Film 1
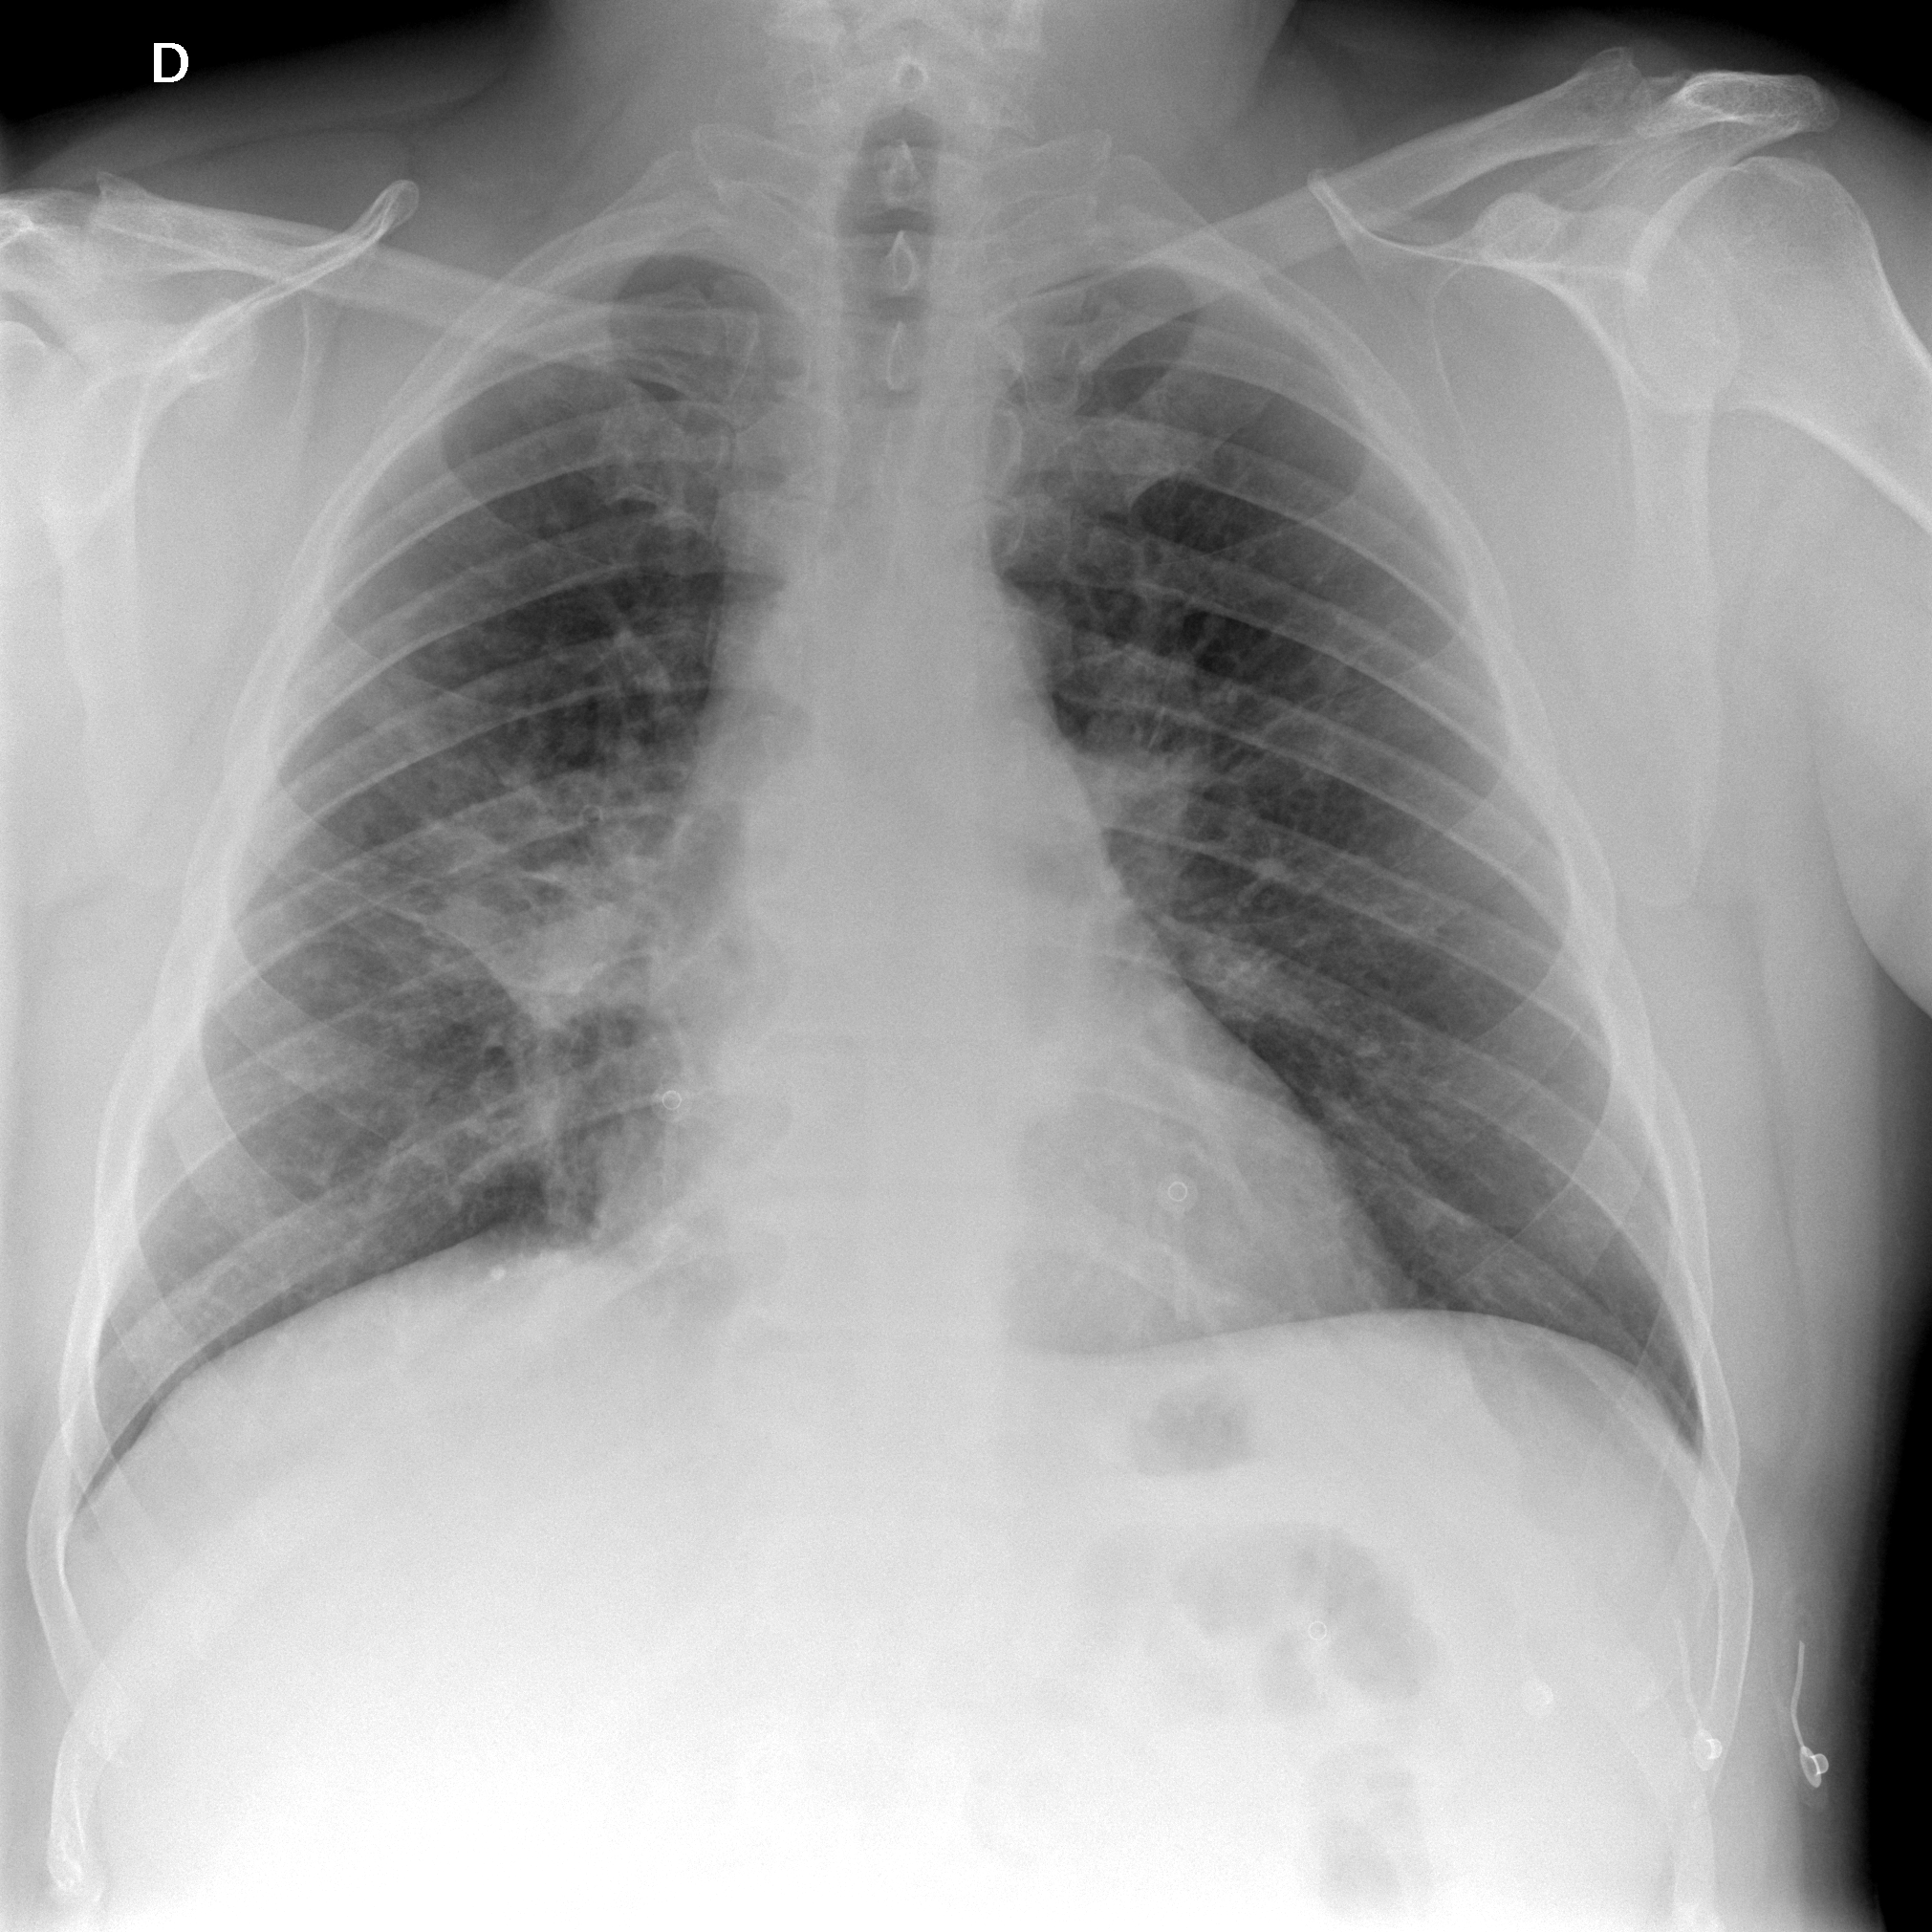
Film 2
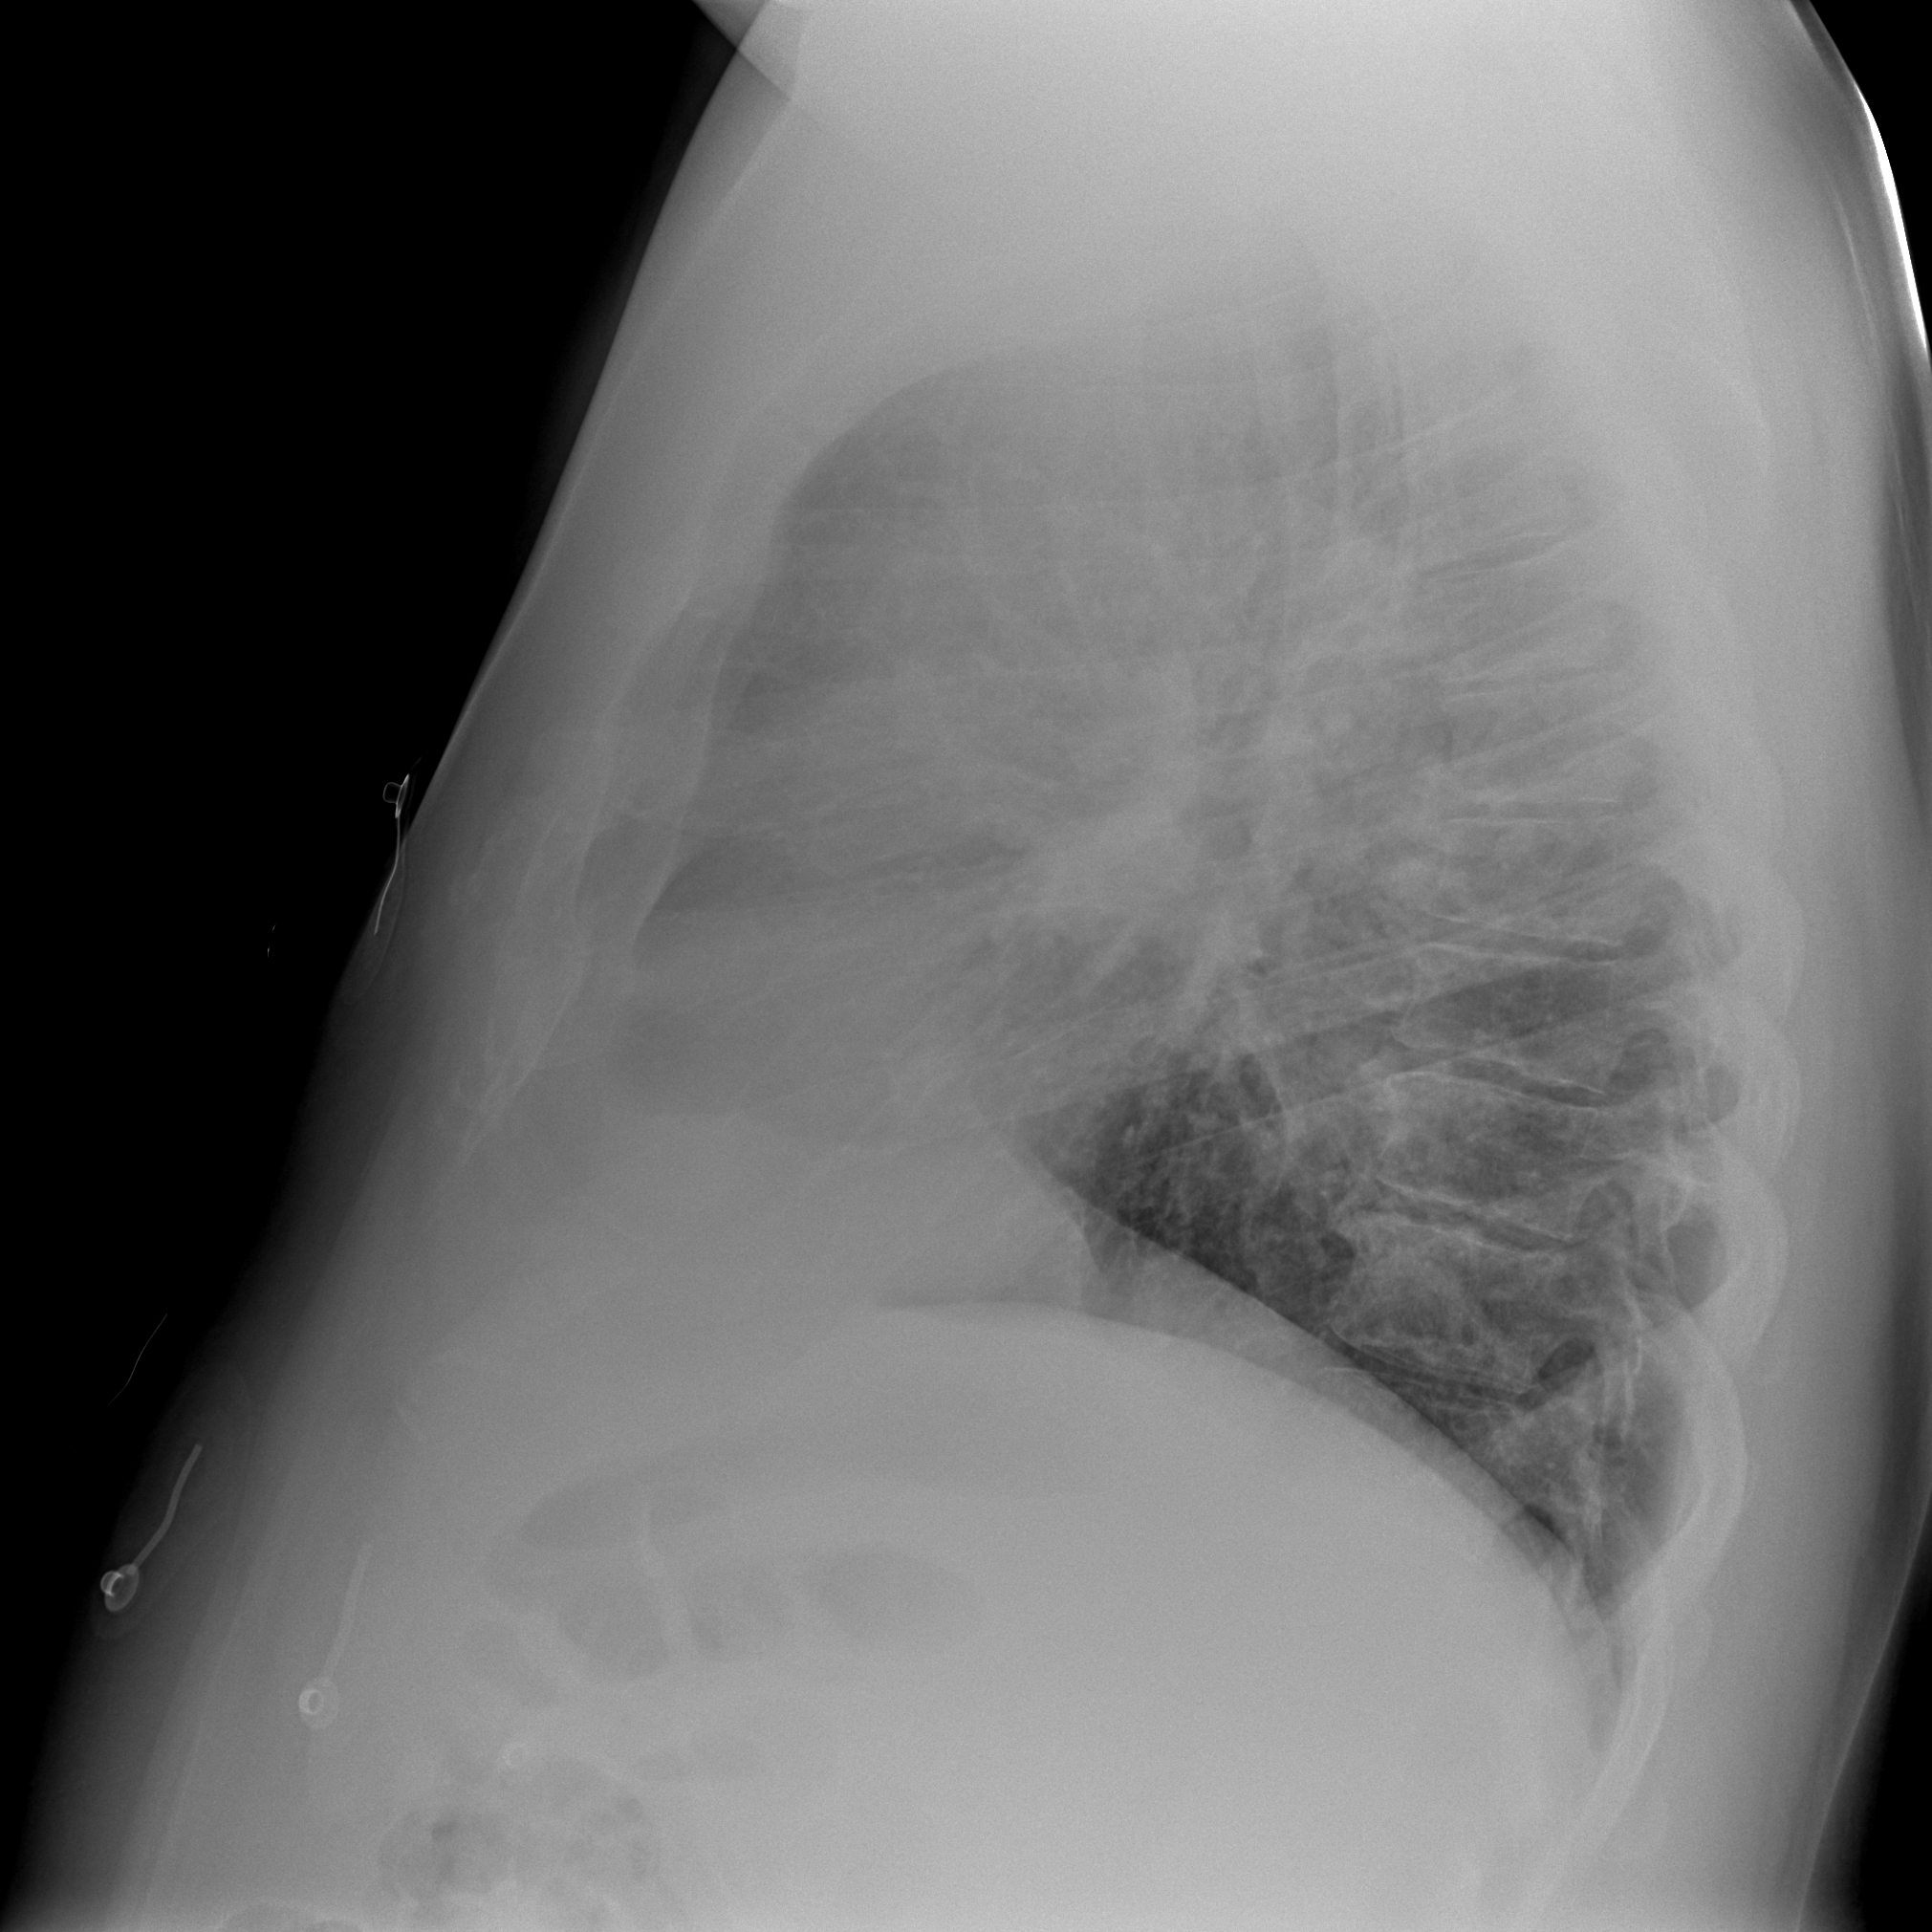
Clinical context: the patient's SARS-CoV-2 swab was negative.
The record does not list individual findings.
Chest X-ray, two images: PA (Film 1), lateral (Film 2).
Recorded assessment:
Abnormal (finding recorded).